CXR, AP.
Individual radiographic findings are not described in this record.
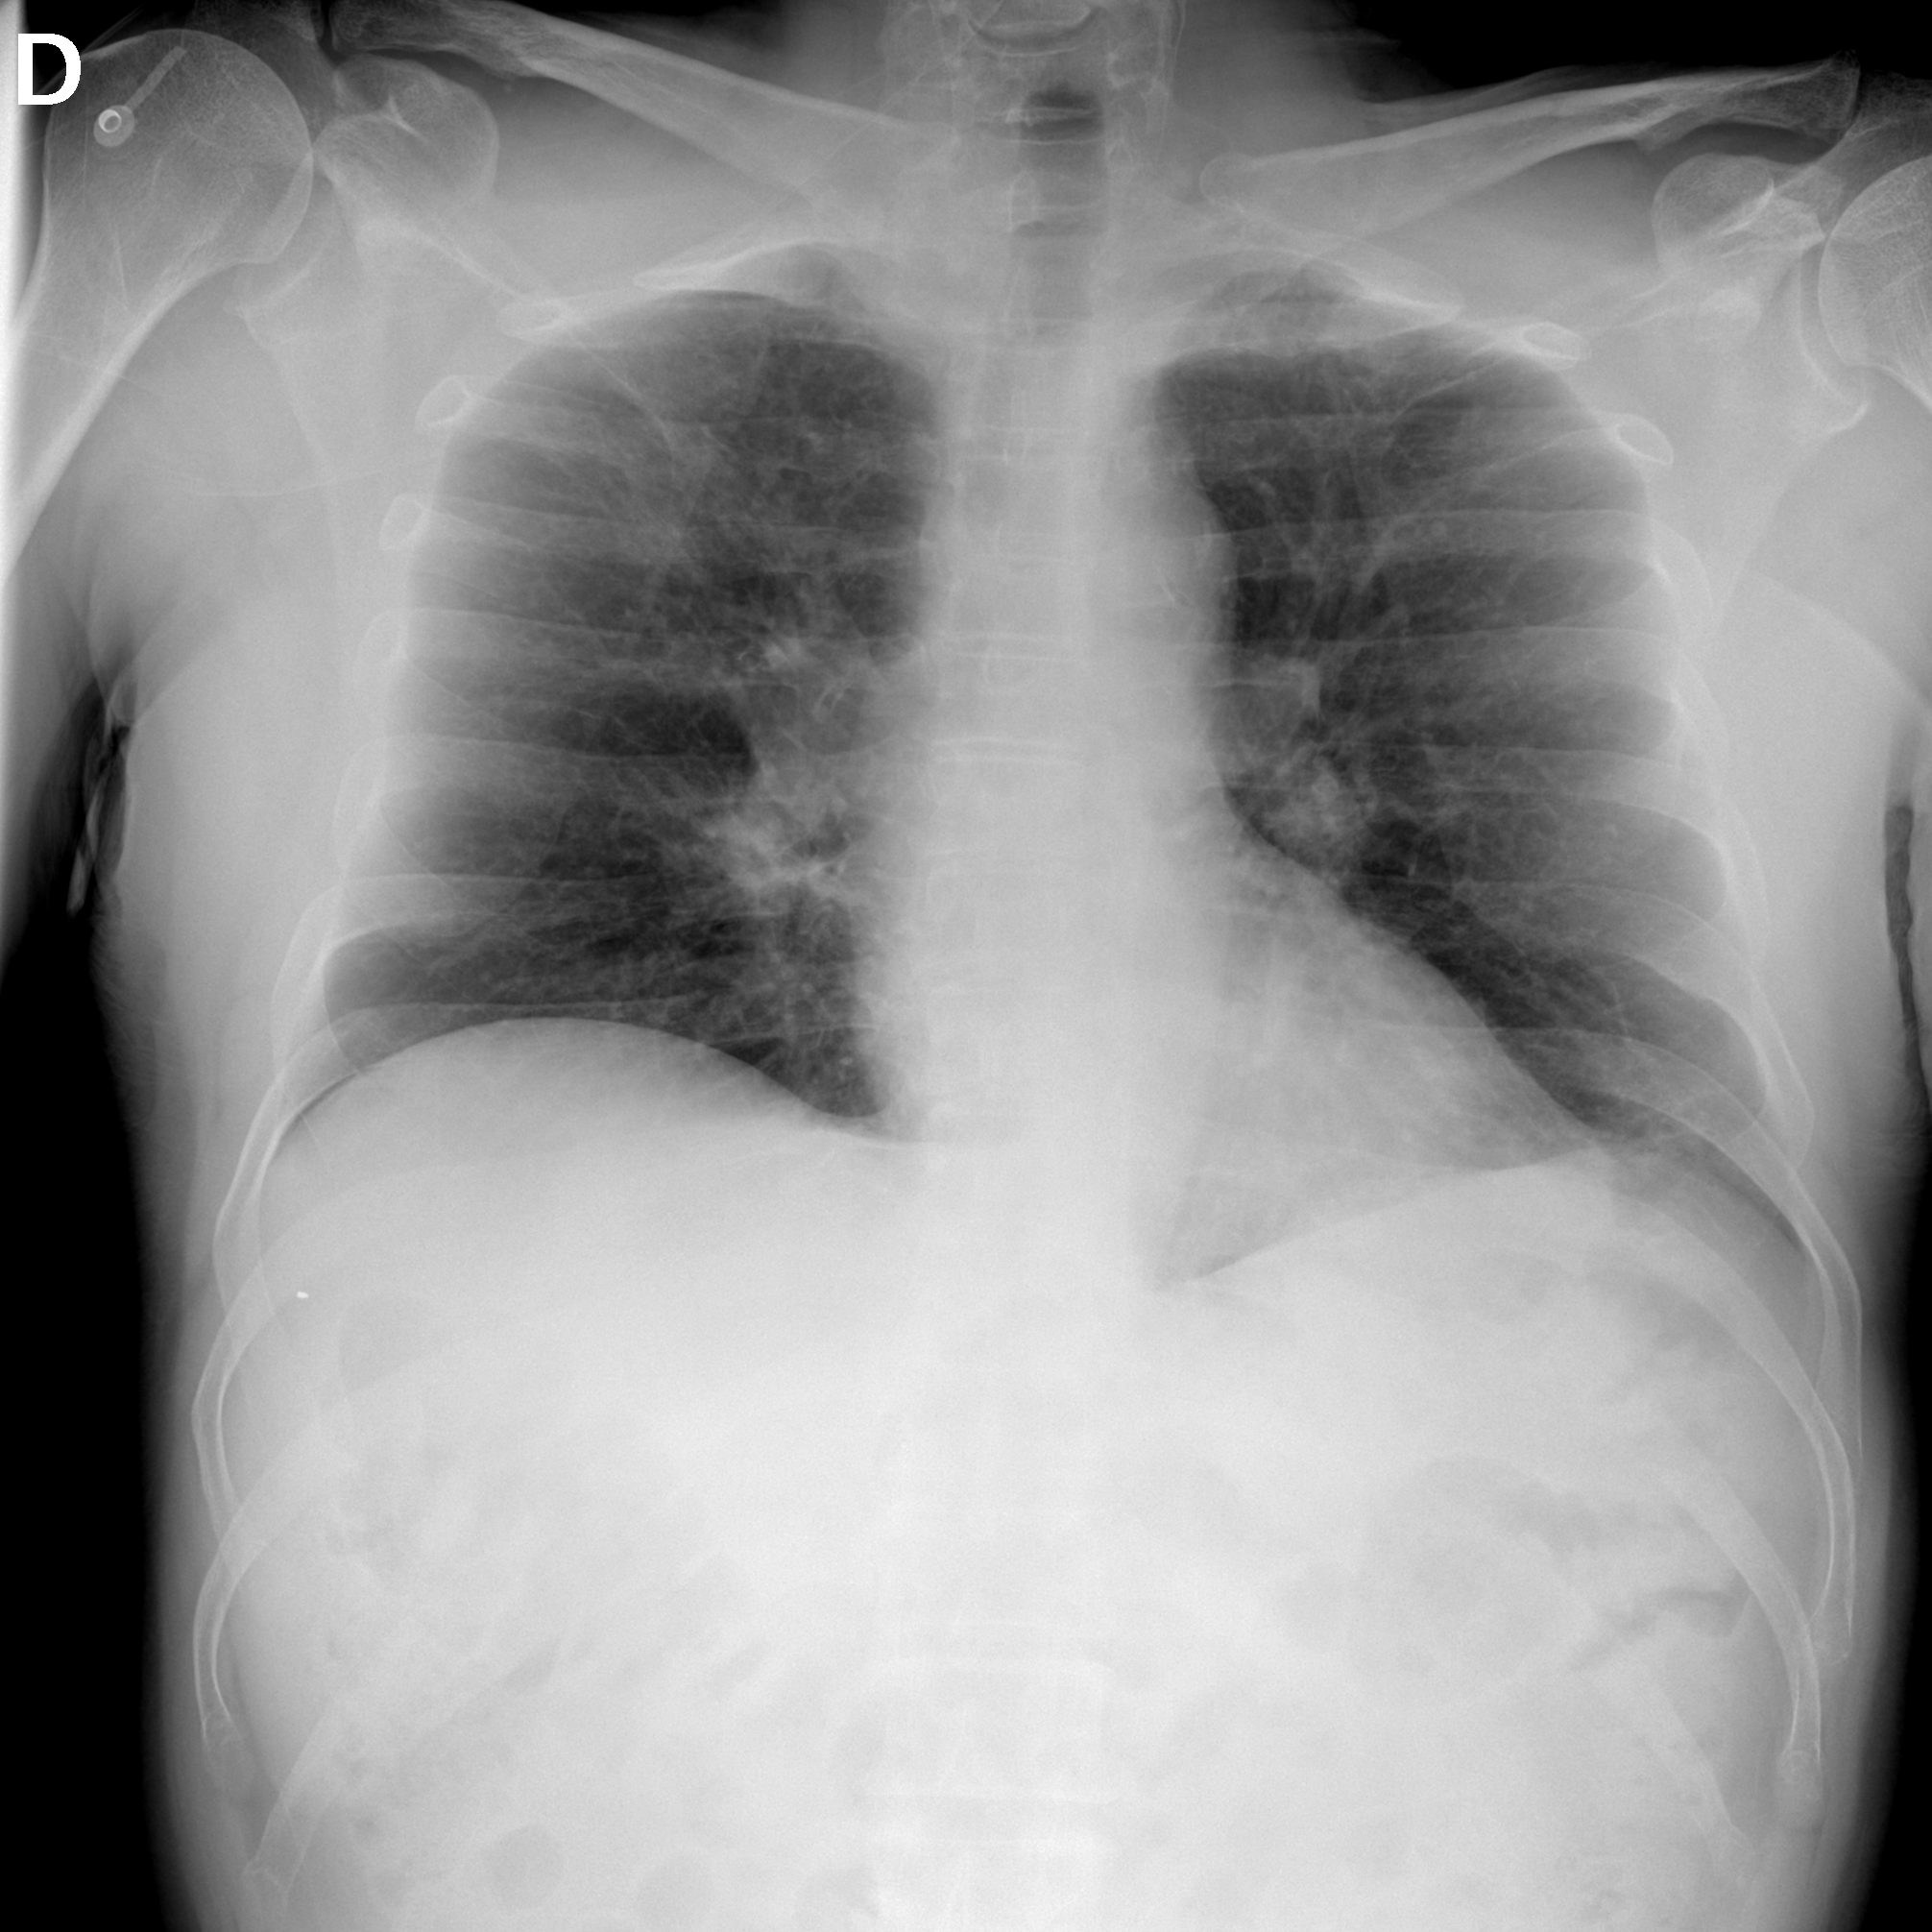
Laboratory testing of a nasopharyngeal swab was positive for SARS-CoV-2.